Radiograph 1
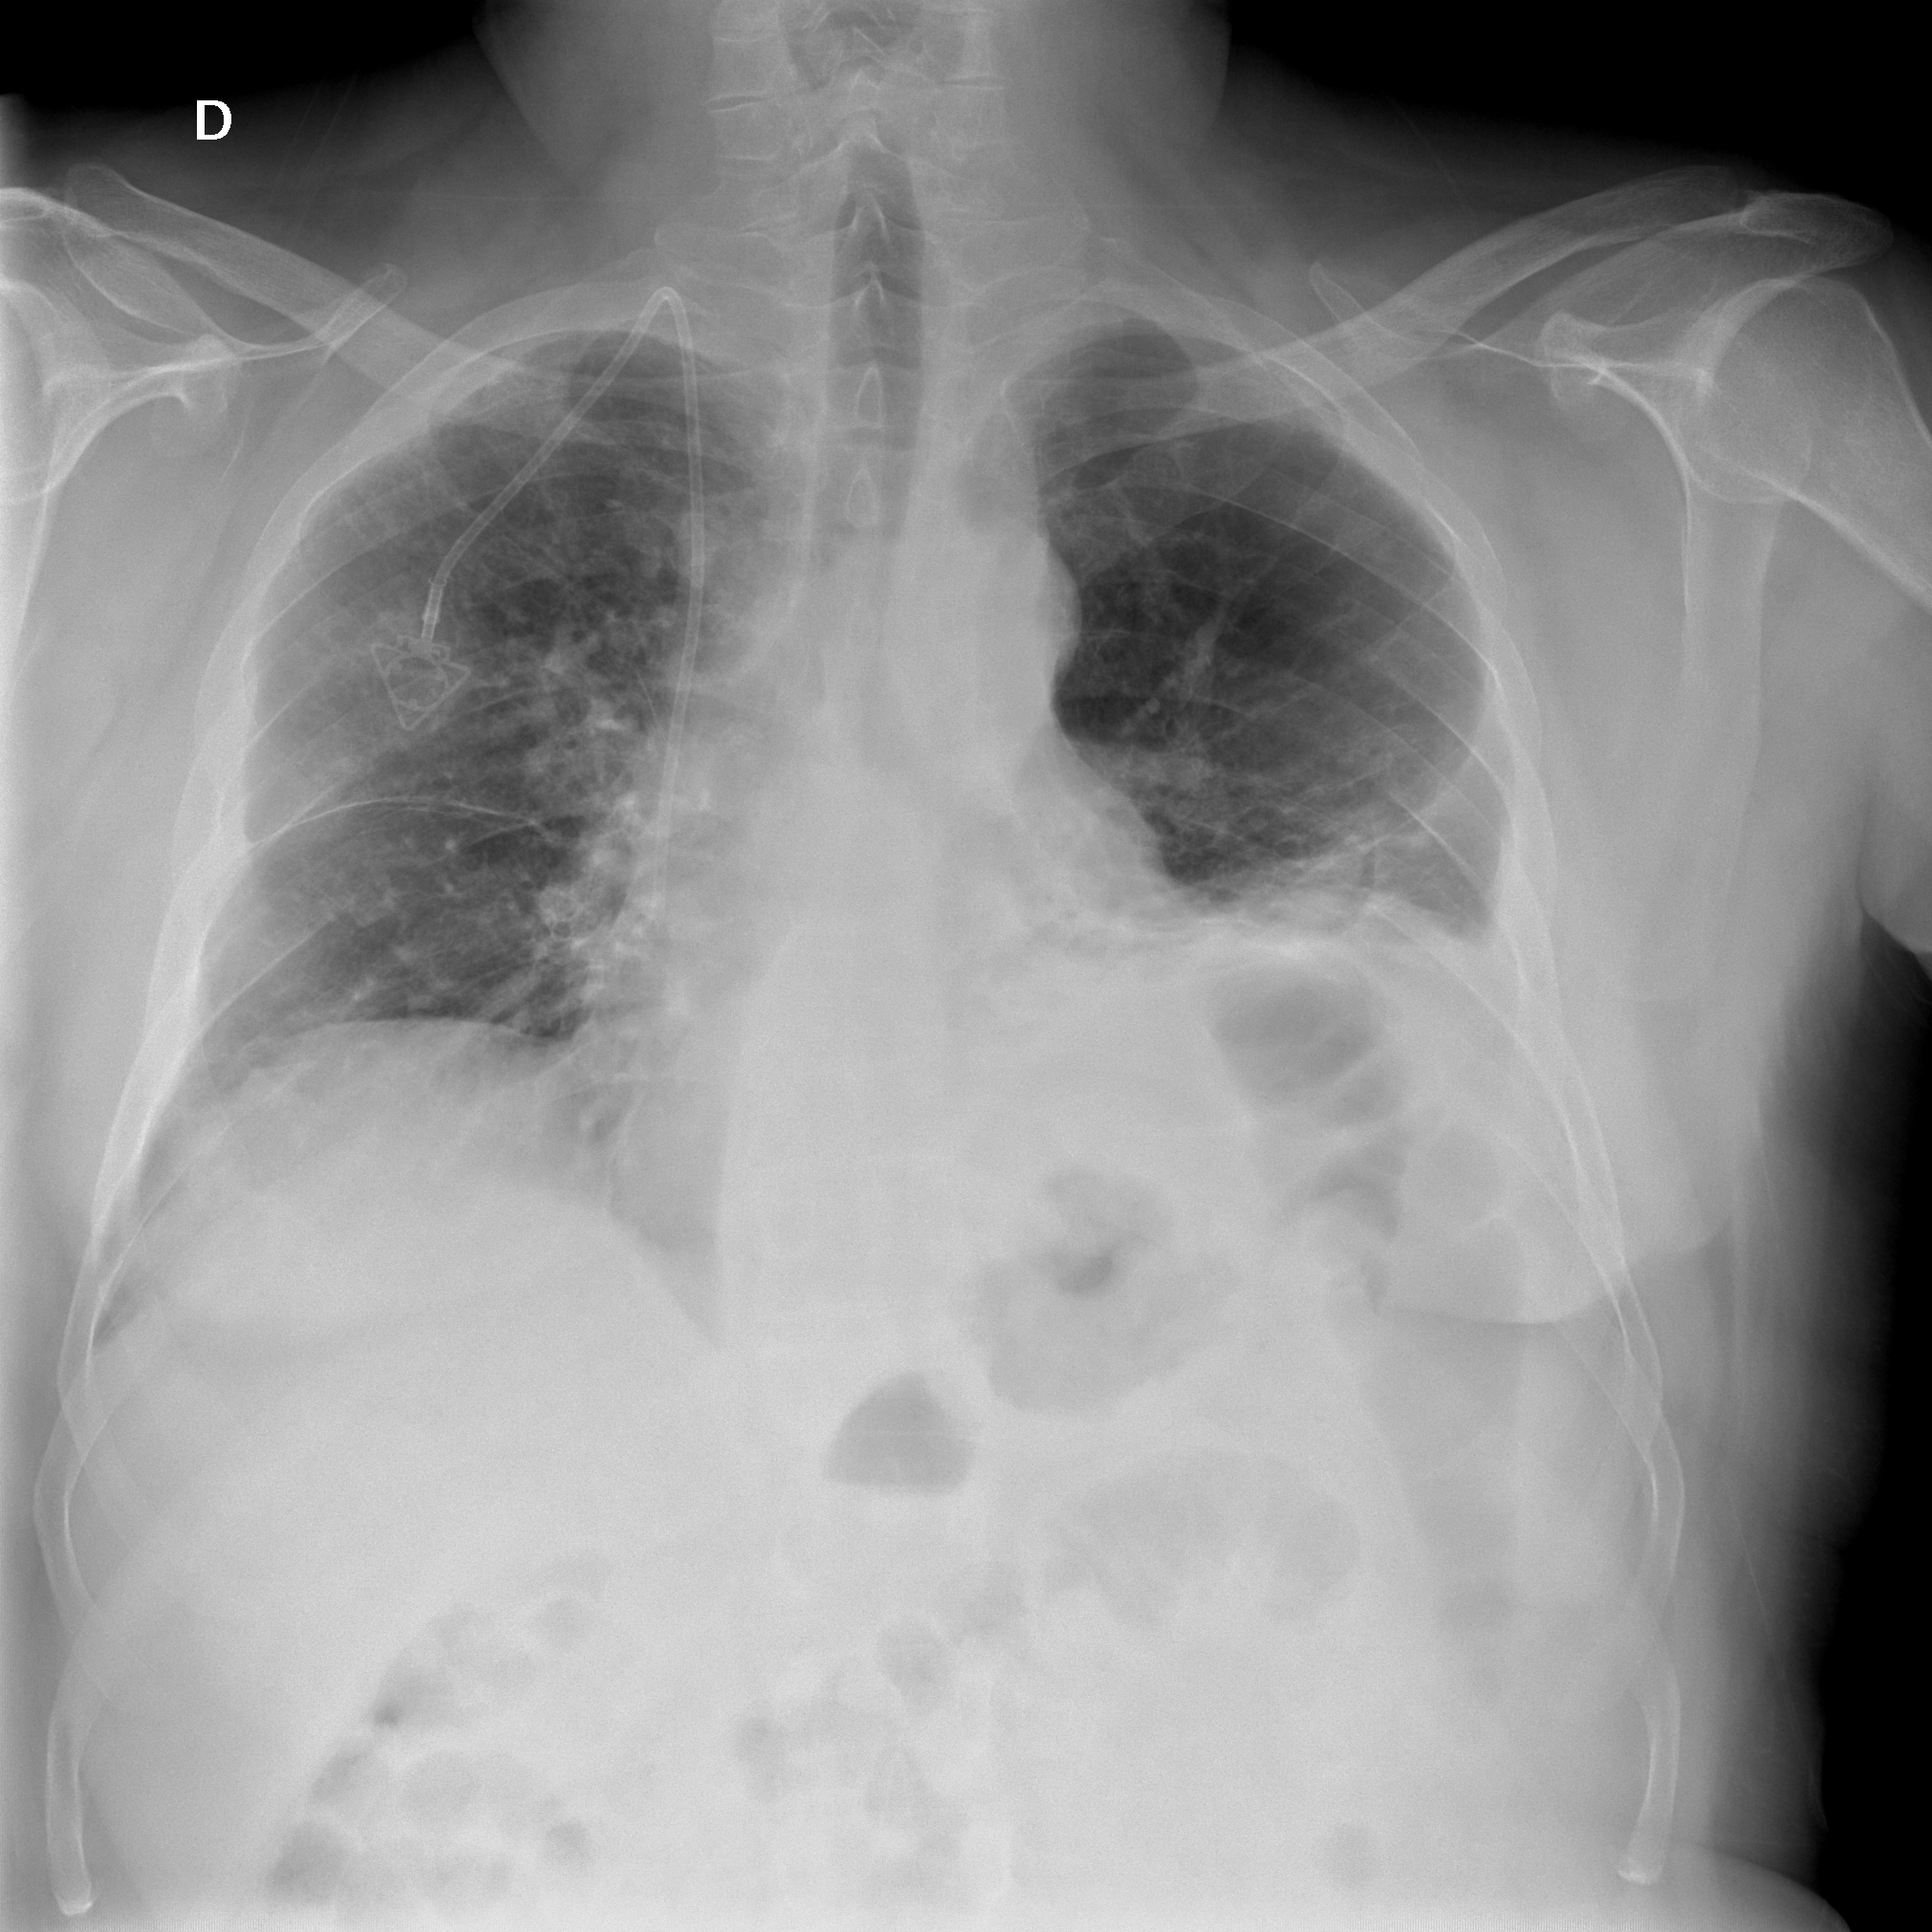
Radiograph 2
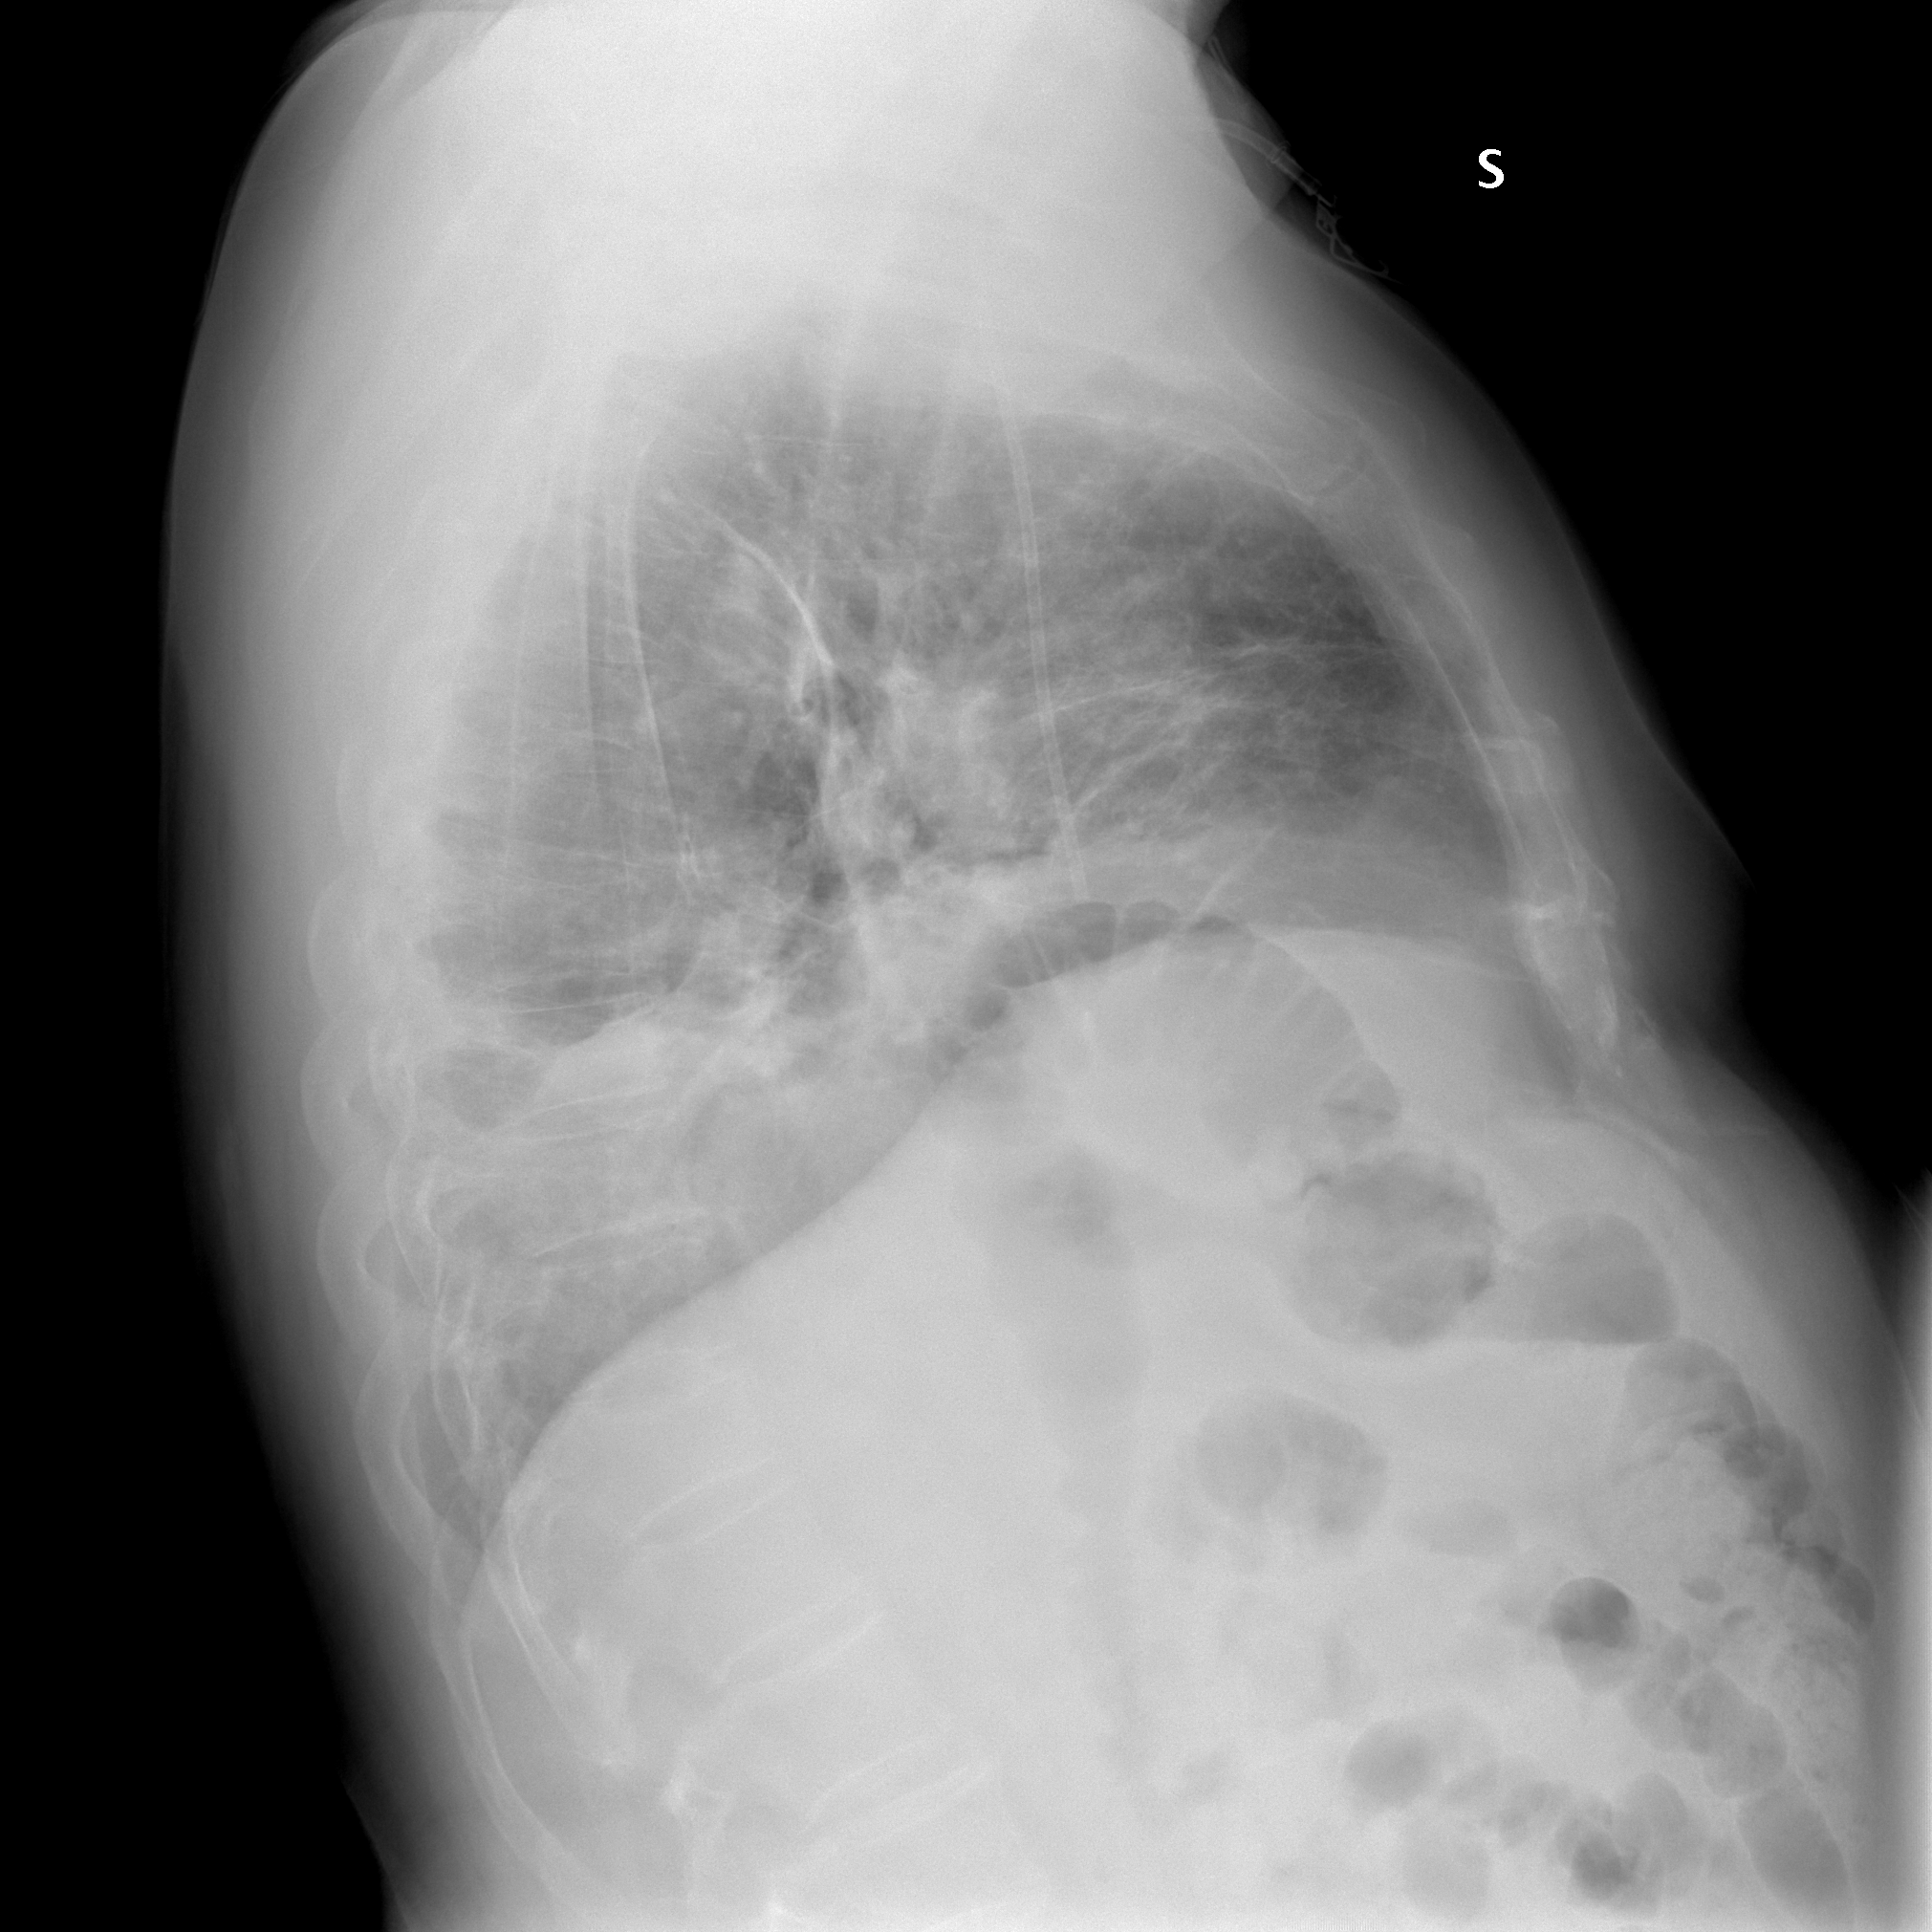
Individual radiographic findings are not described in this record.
Chest X-ray, two images: PA (Radiograph 1), lateral (Radiograph 2).
Laboratory testing of a nasopharyngeal swab was negative for SARS-CoV-2.
A radiological abnormality was recorded.